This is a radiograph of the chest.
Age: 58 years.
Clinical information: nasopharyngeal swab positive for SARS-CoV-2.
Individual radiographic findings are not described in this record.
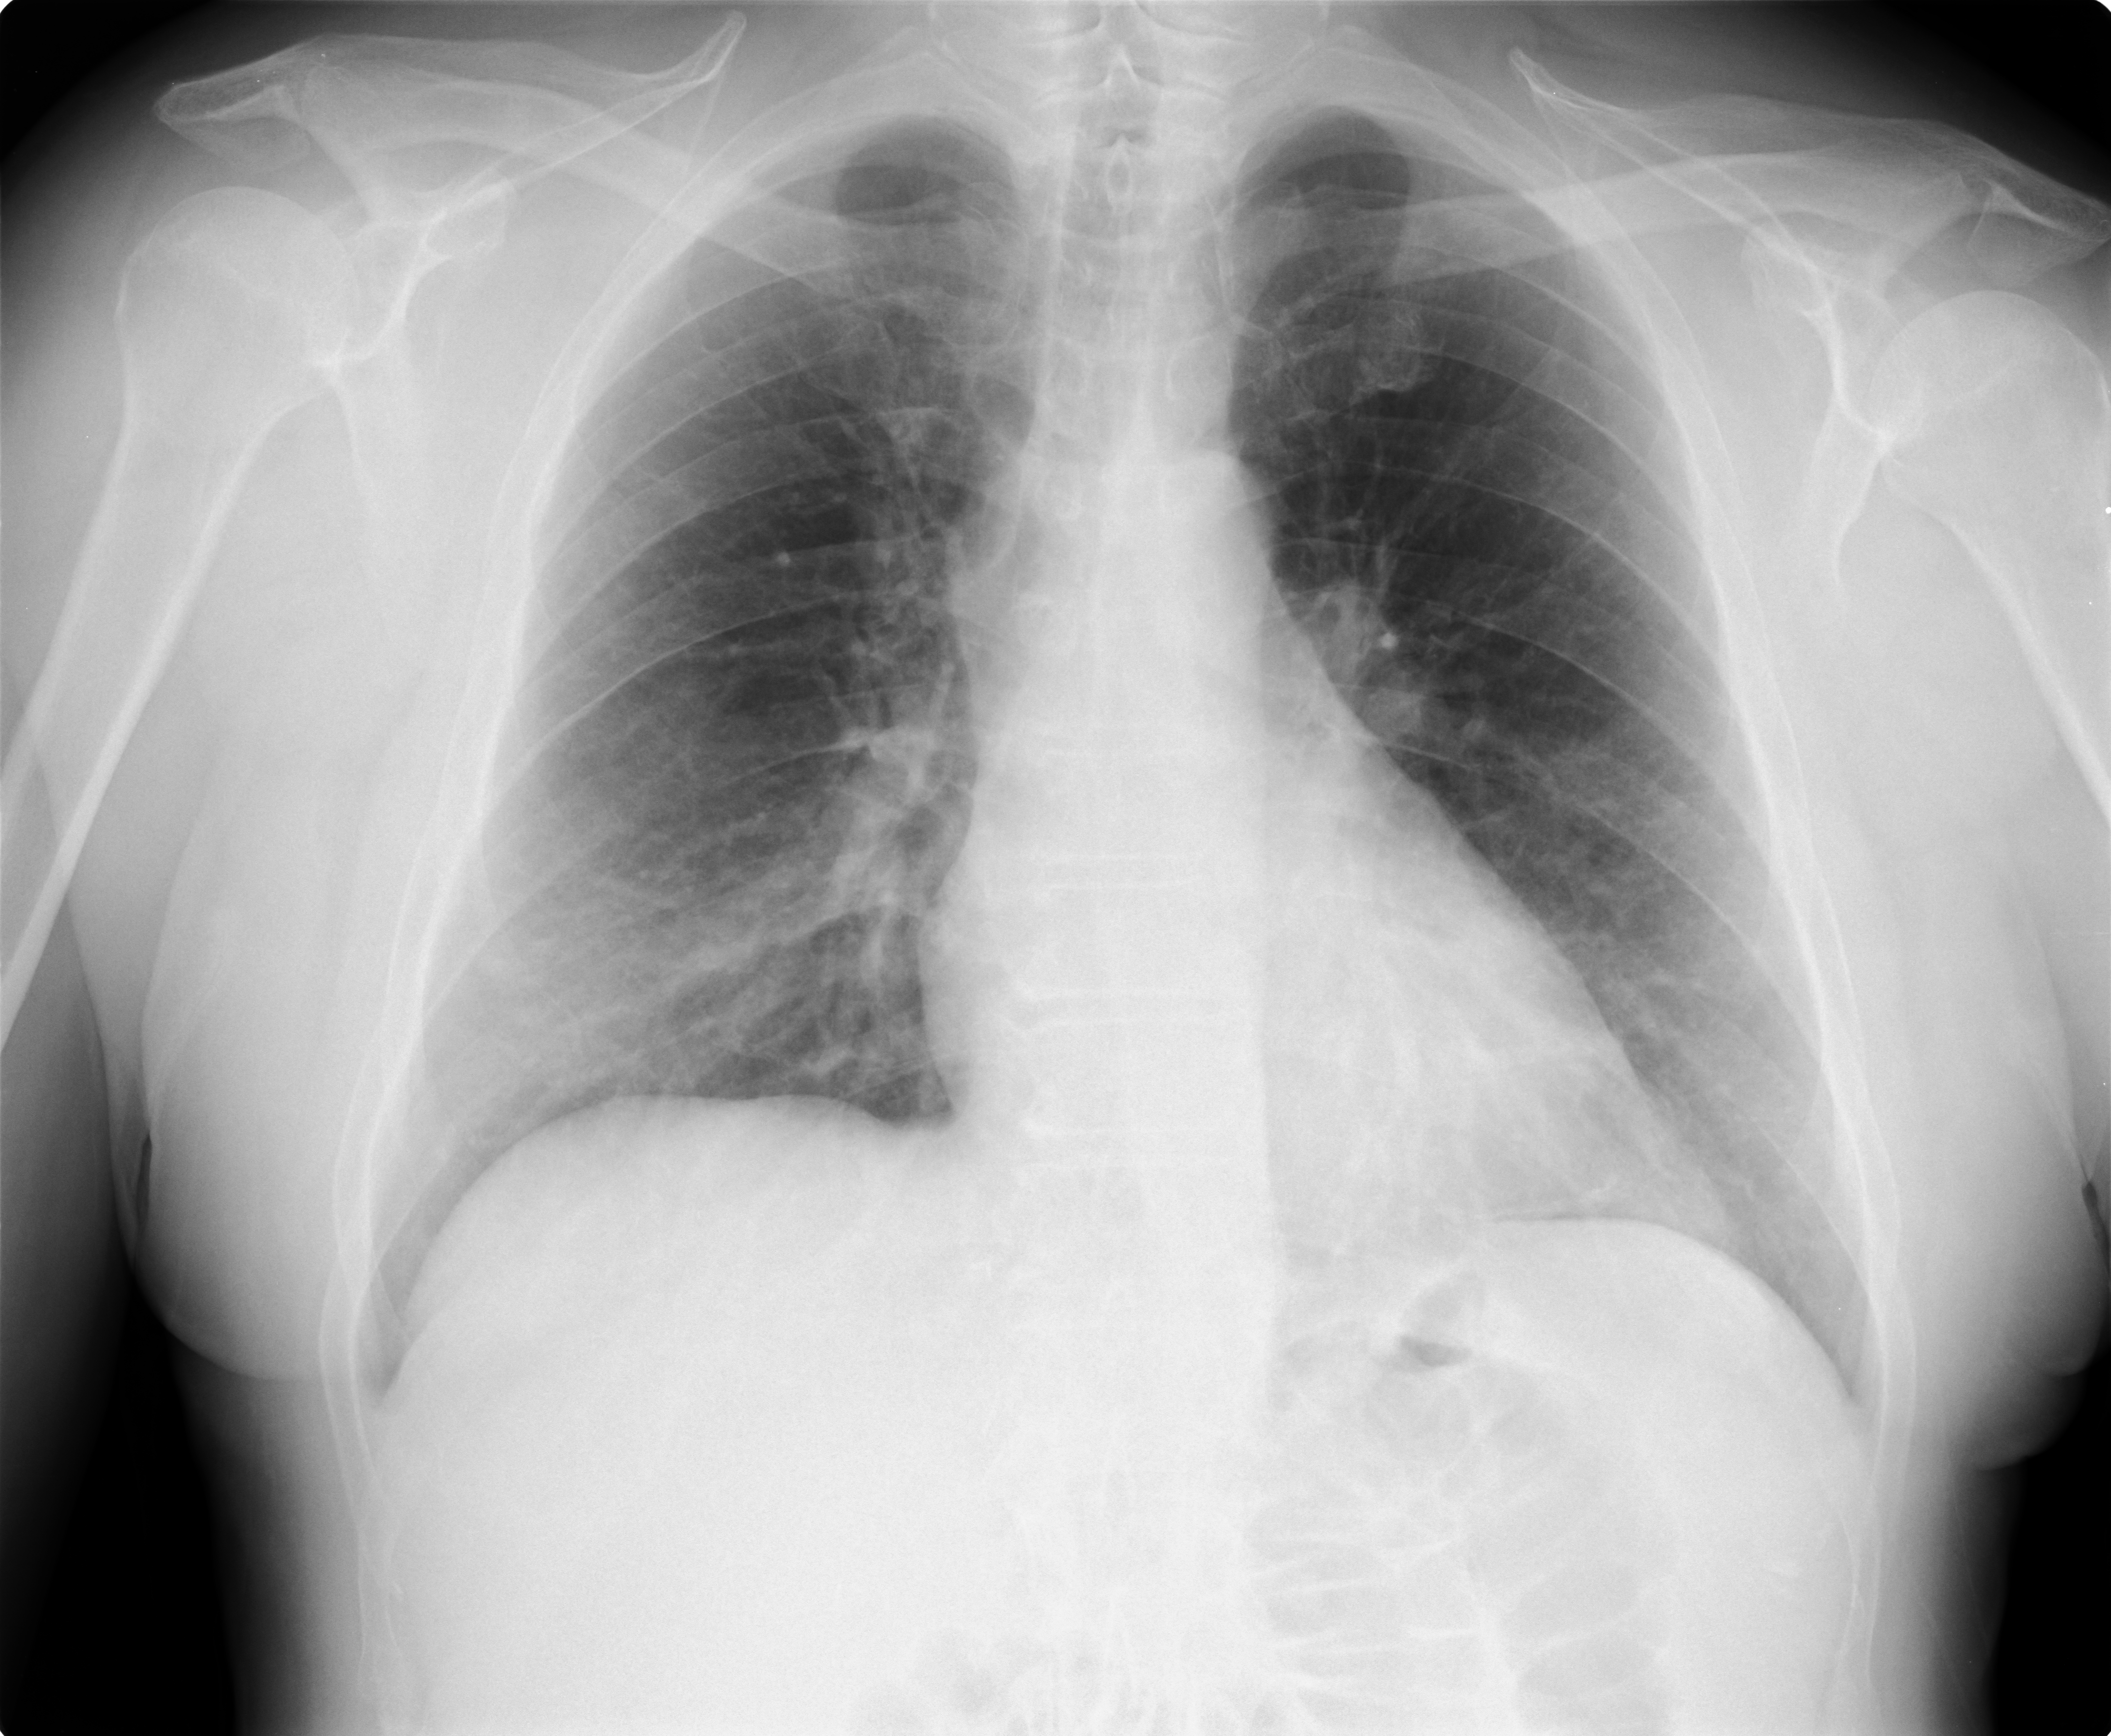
Patient sex: male
Radiologists' label: no apparent lung pathology